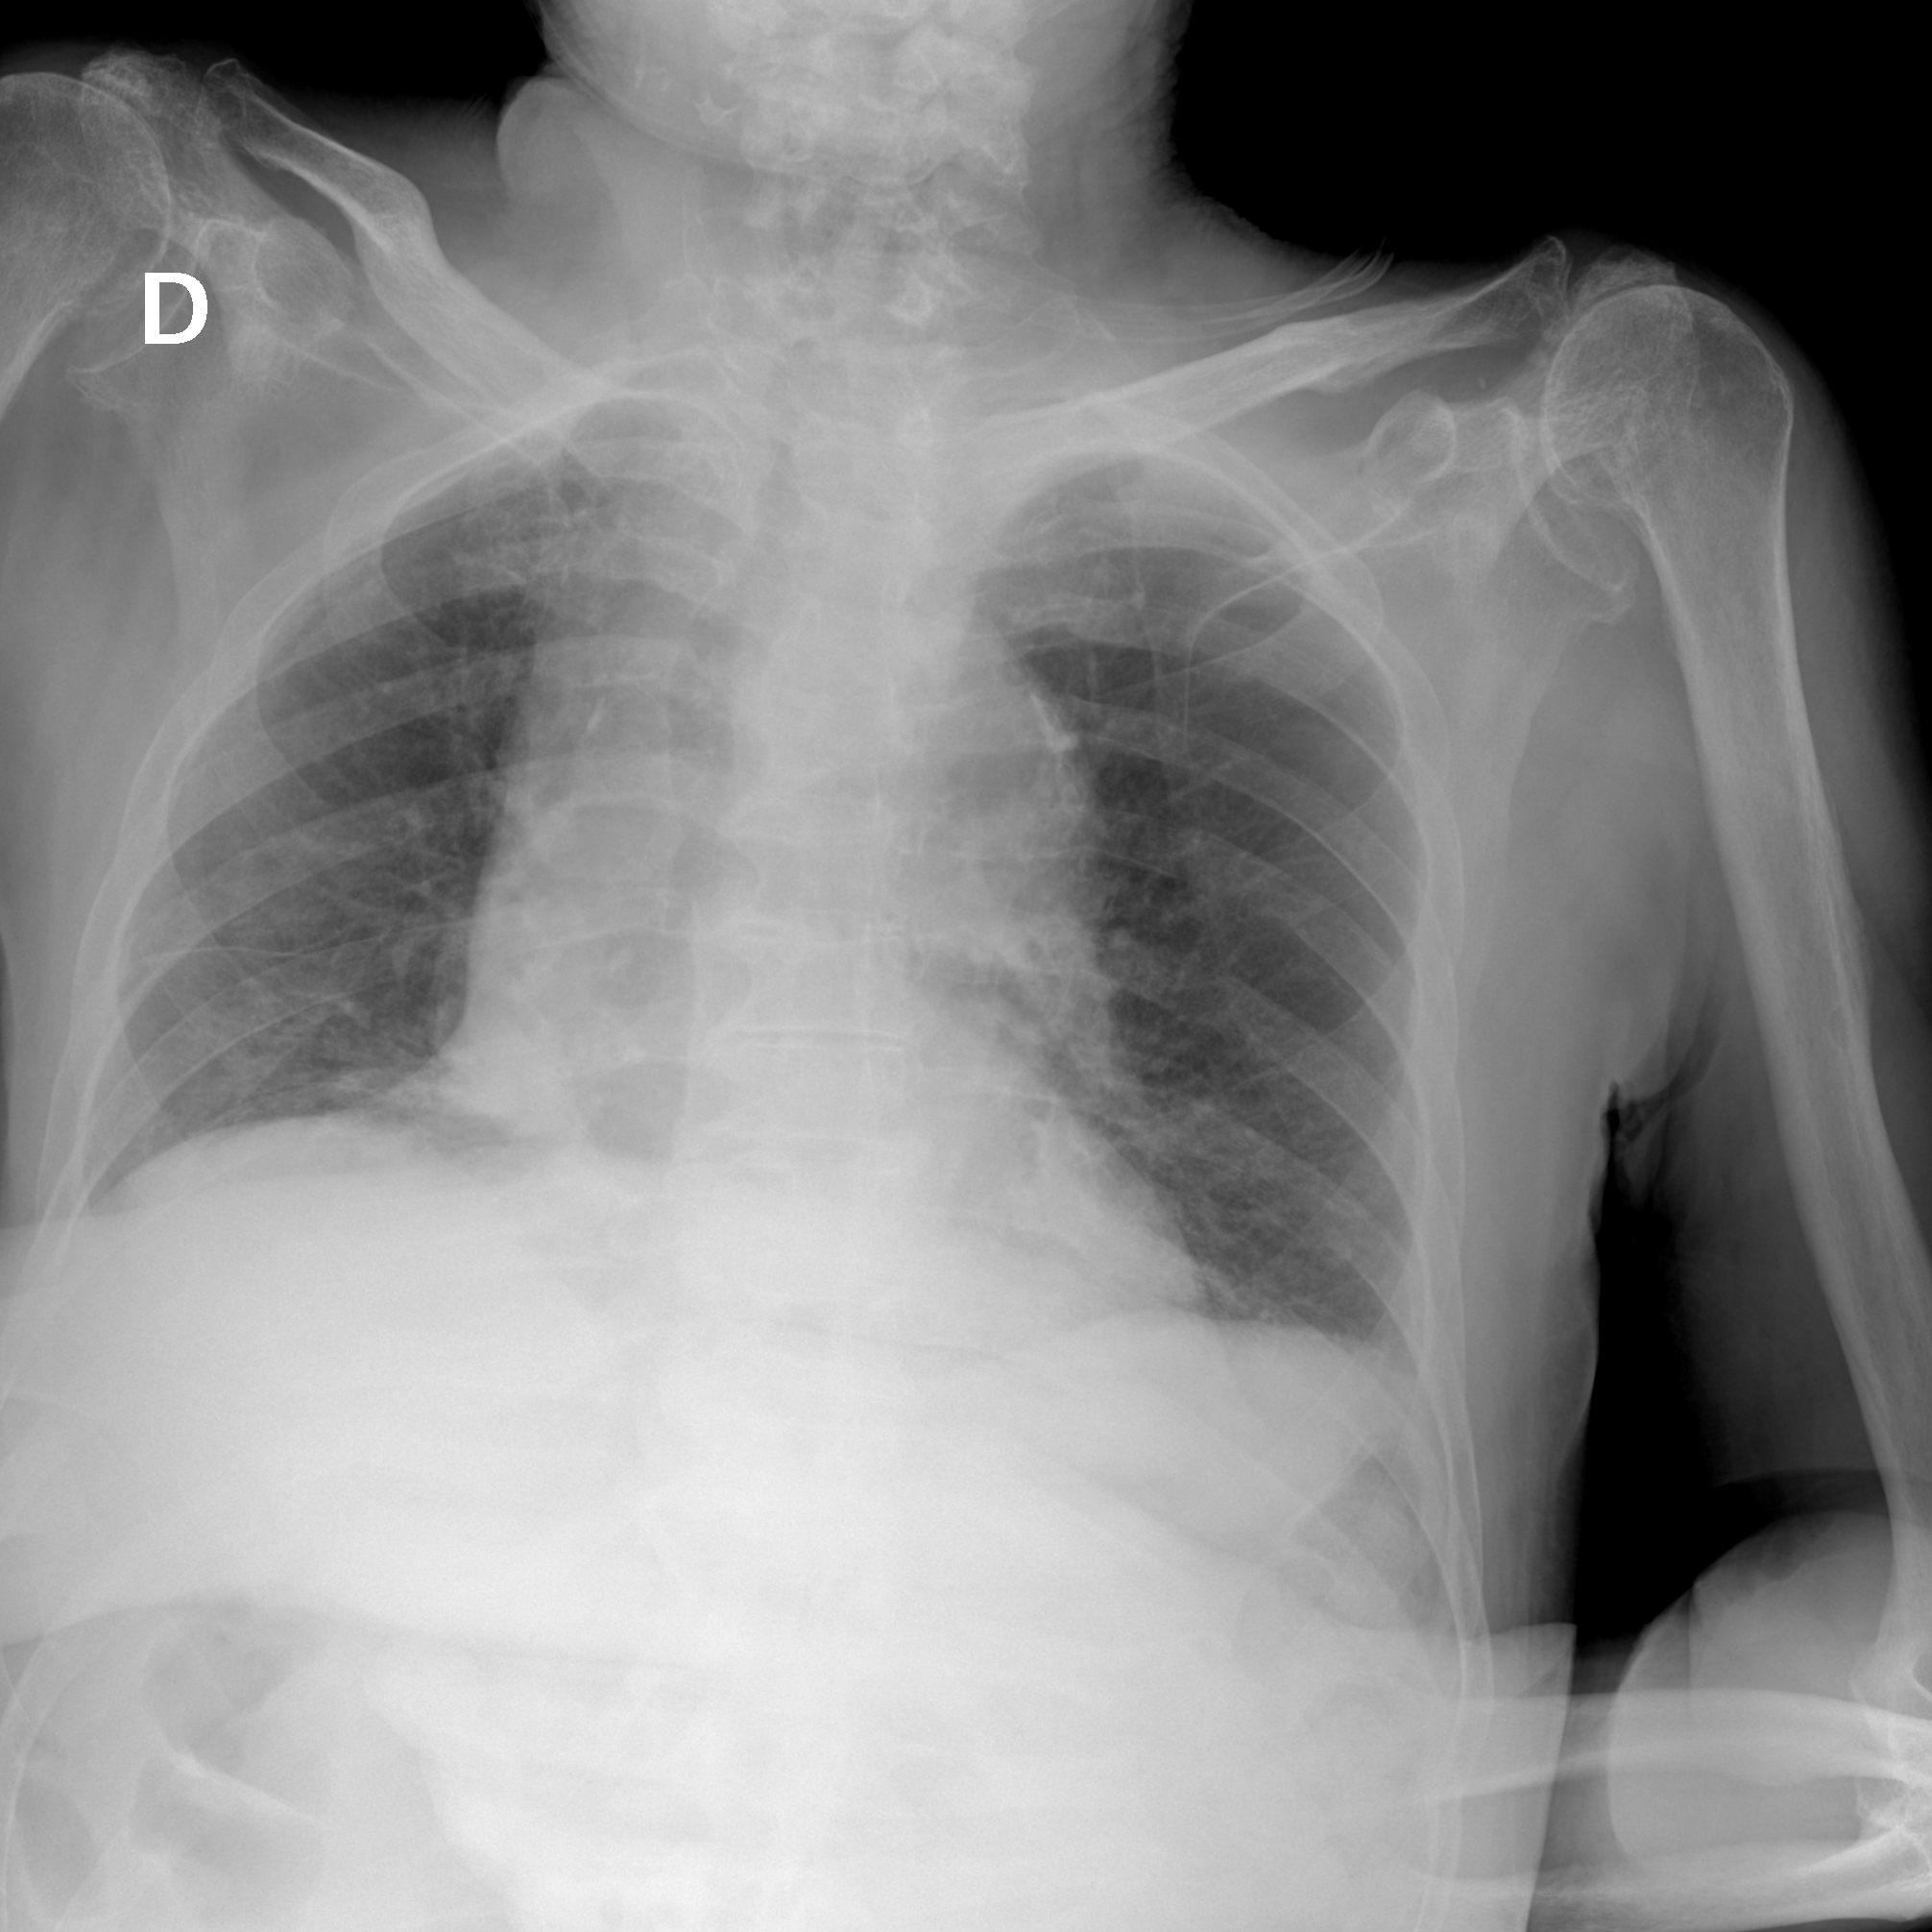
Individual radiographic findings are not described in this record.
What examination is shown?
Plain film of the chest, anteroposterior (AP) view.
Laboratory testing of a nasopharyngeal swab was positive for SARS-CoV-2.